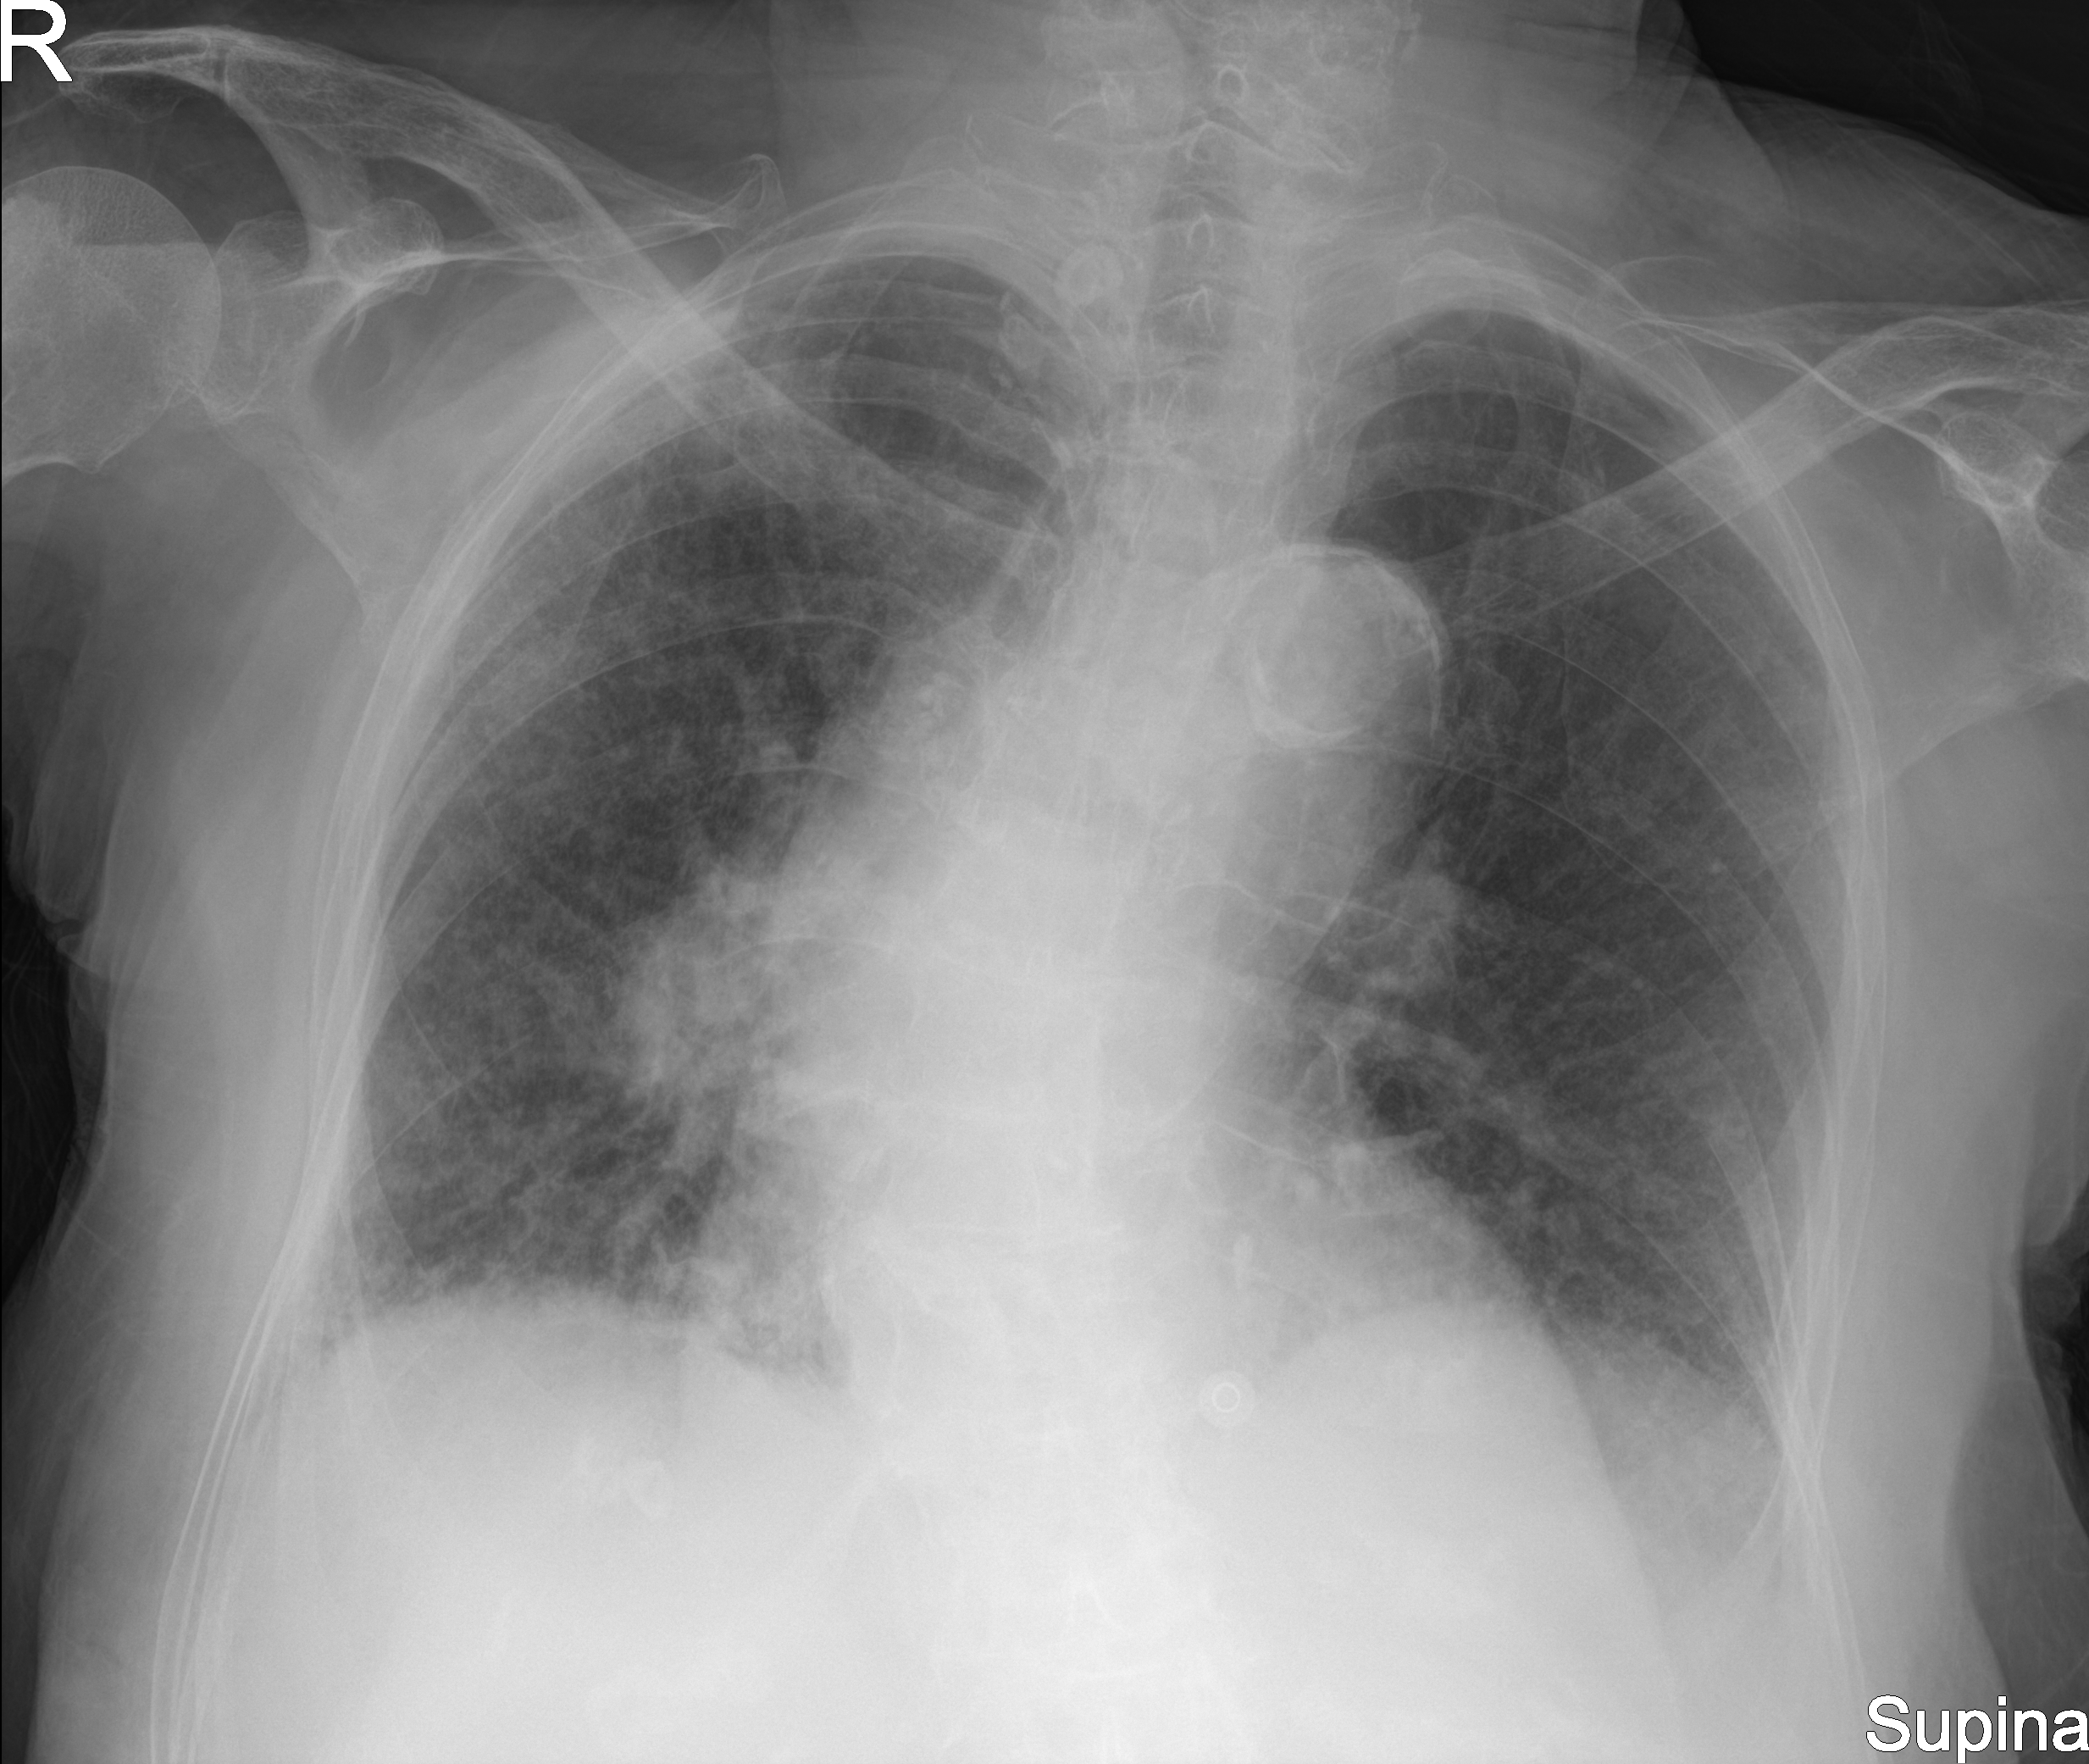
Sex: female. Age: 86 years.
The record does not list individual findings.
Chest radiograph, AP view.
Laboratory testing of a nasopharyngeal swab was positive for SARS-CoV-2.